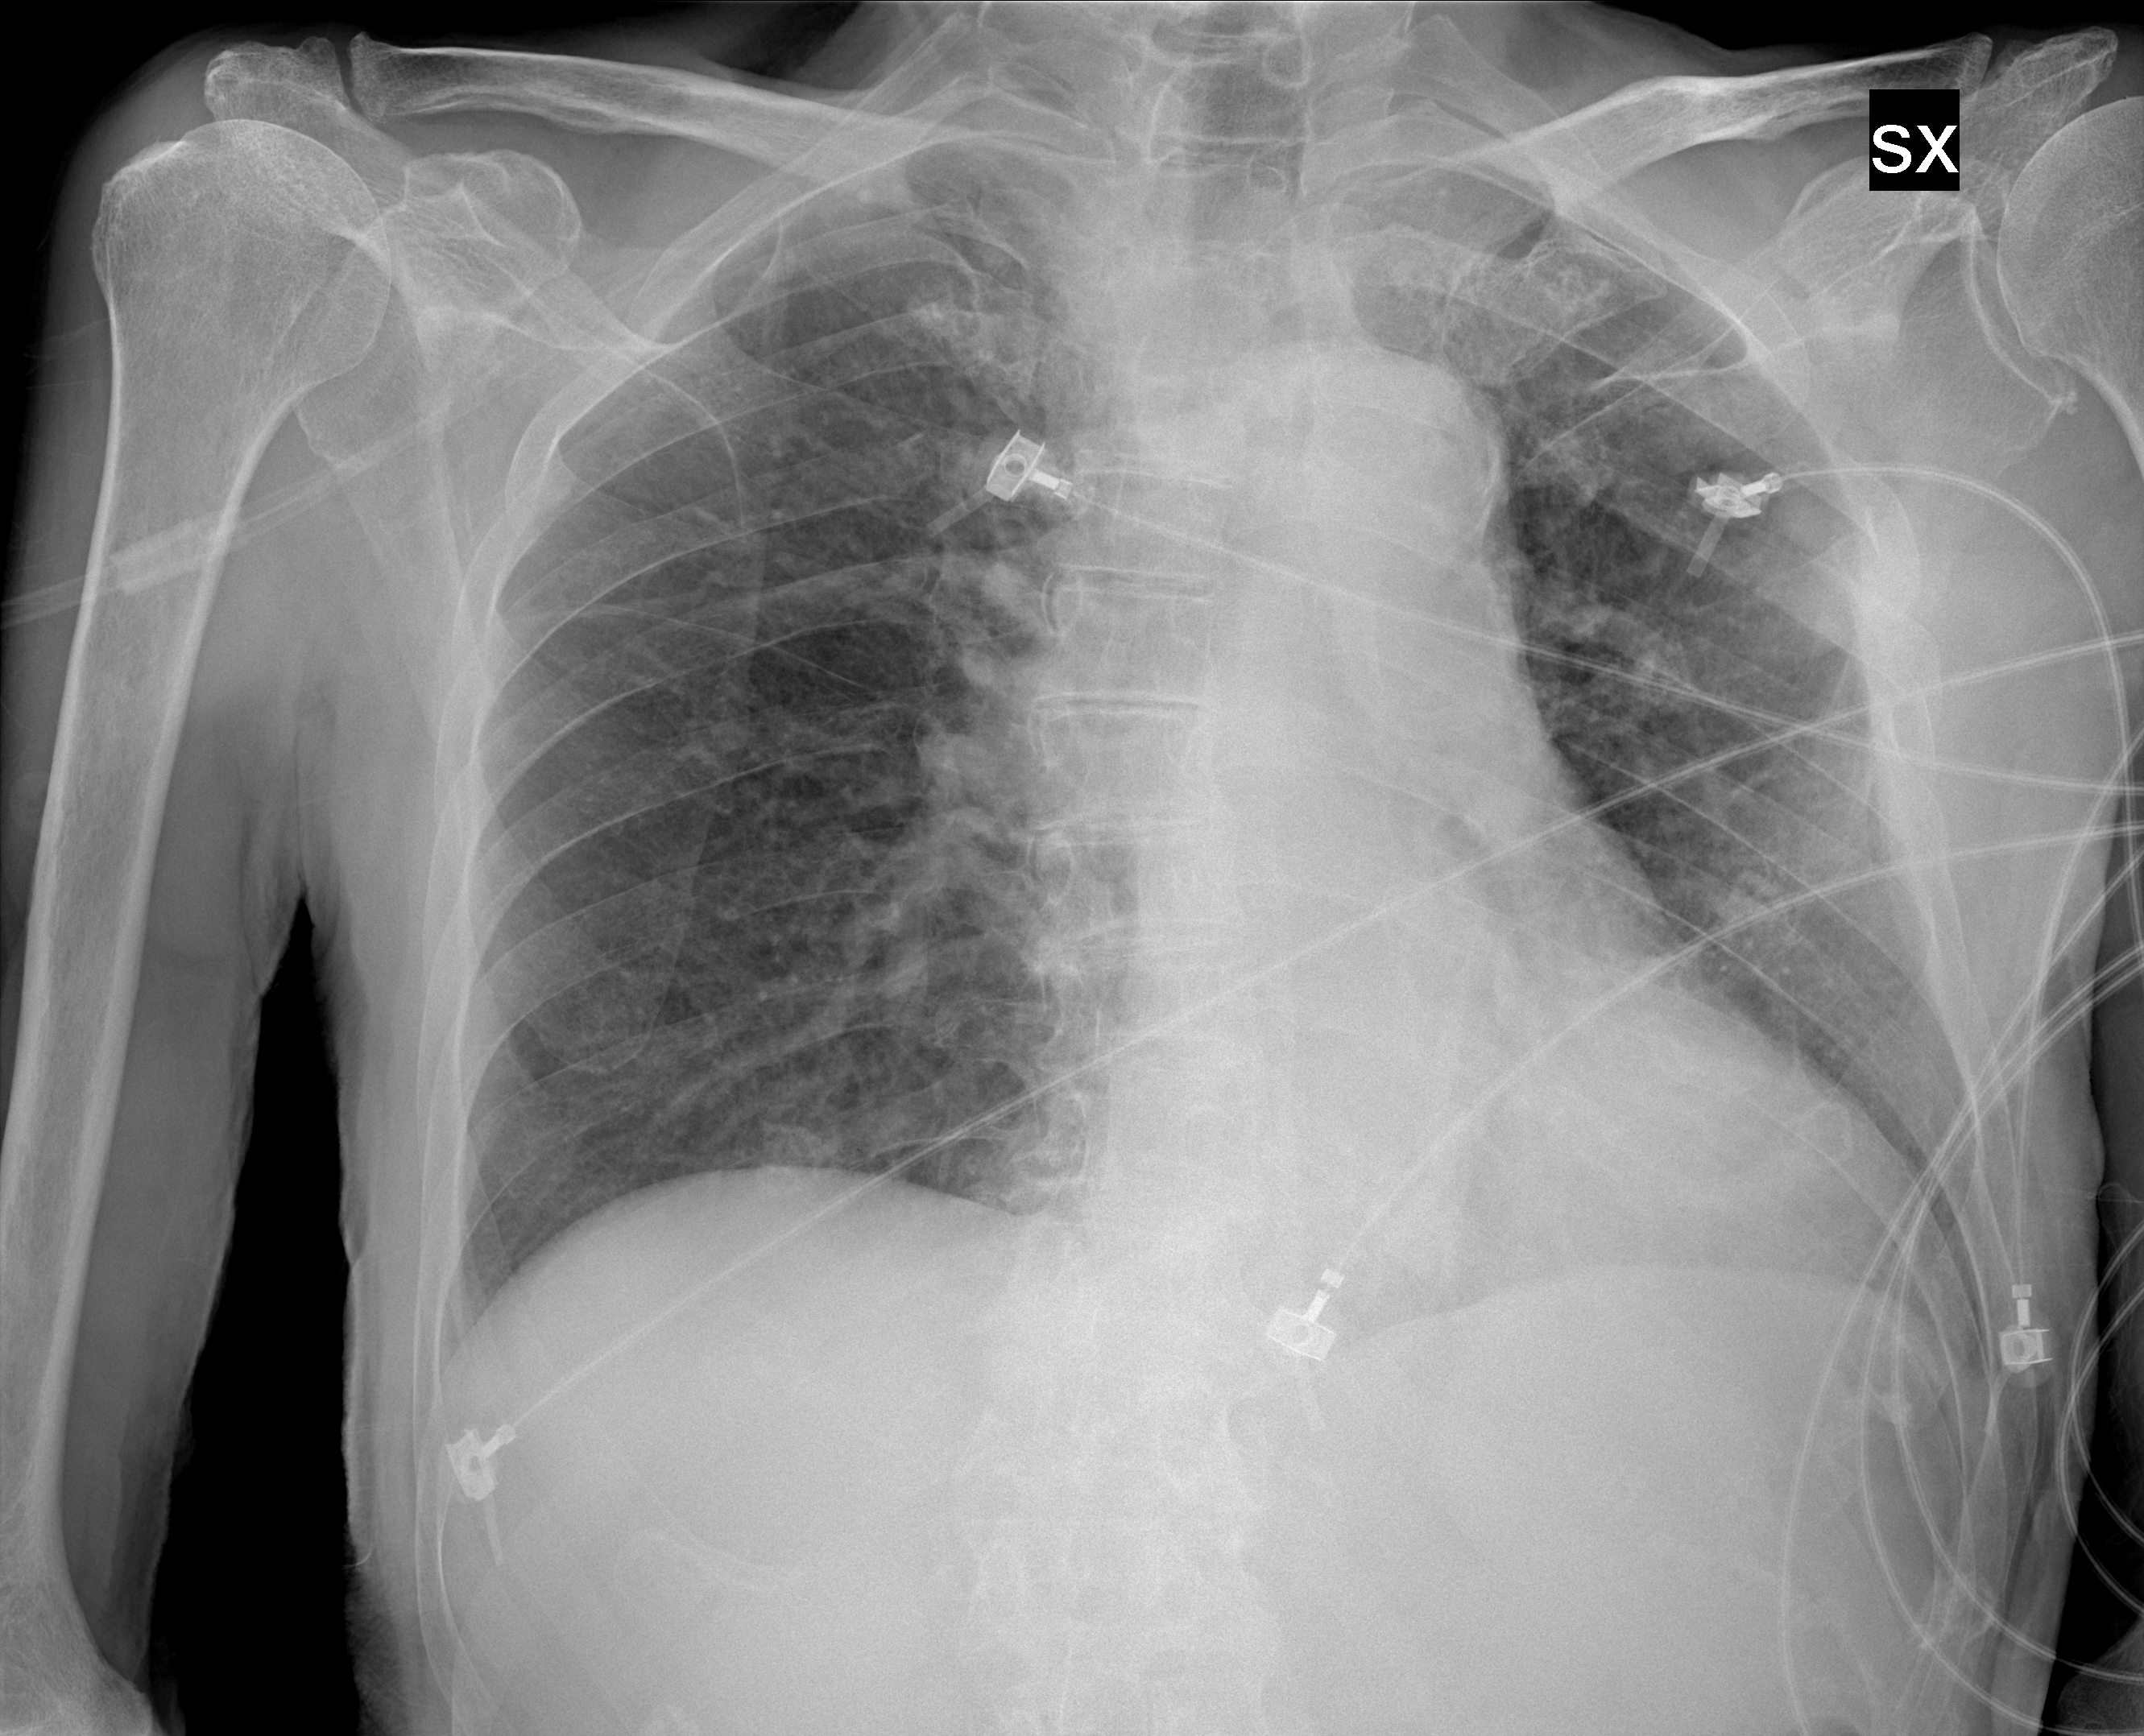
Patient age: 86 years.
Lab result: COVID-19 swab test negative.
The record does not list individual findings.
Radiograph of the thorax.
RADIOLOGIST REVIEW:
No apparent lung abnormality.